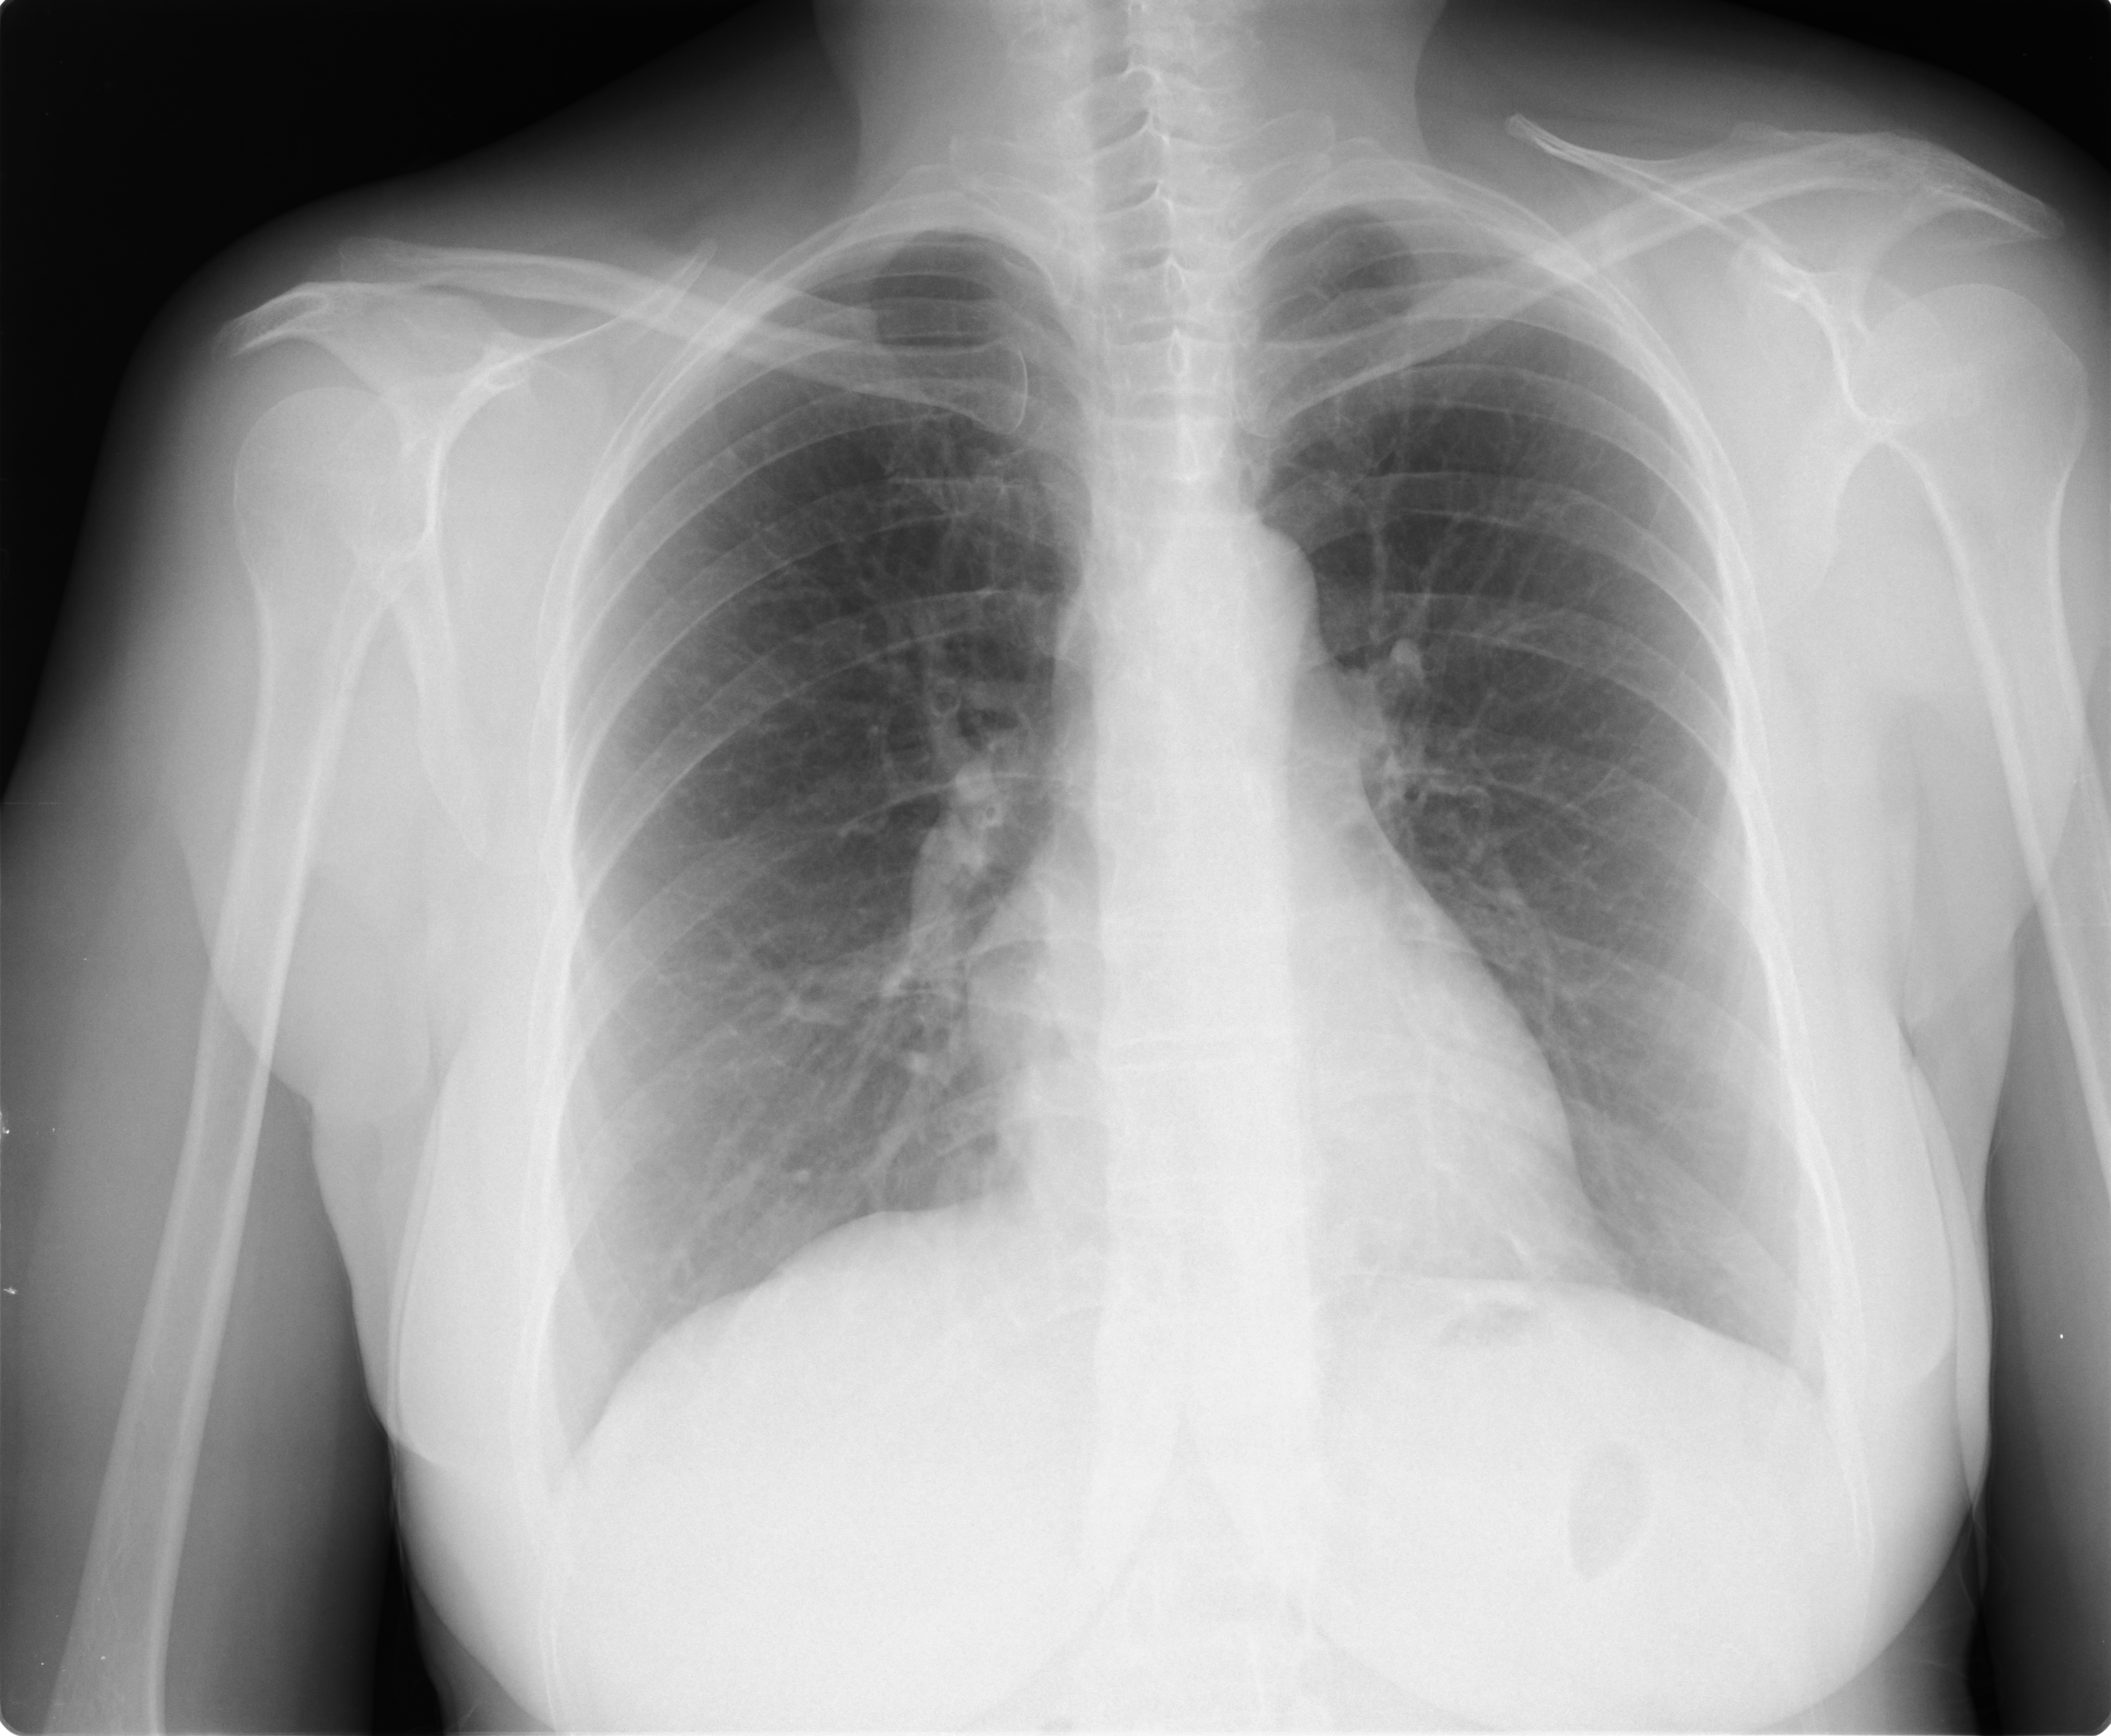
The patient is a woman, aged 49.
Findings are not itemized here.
Chest radiograph.
Review by radiologists found no apparent lung pathology.
The patient tested negative for COVID-19 on a nasopharyngeal swab.